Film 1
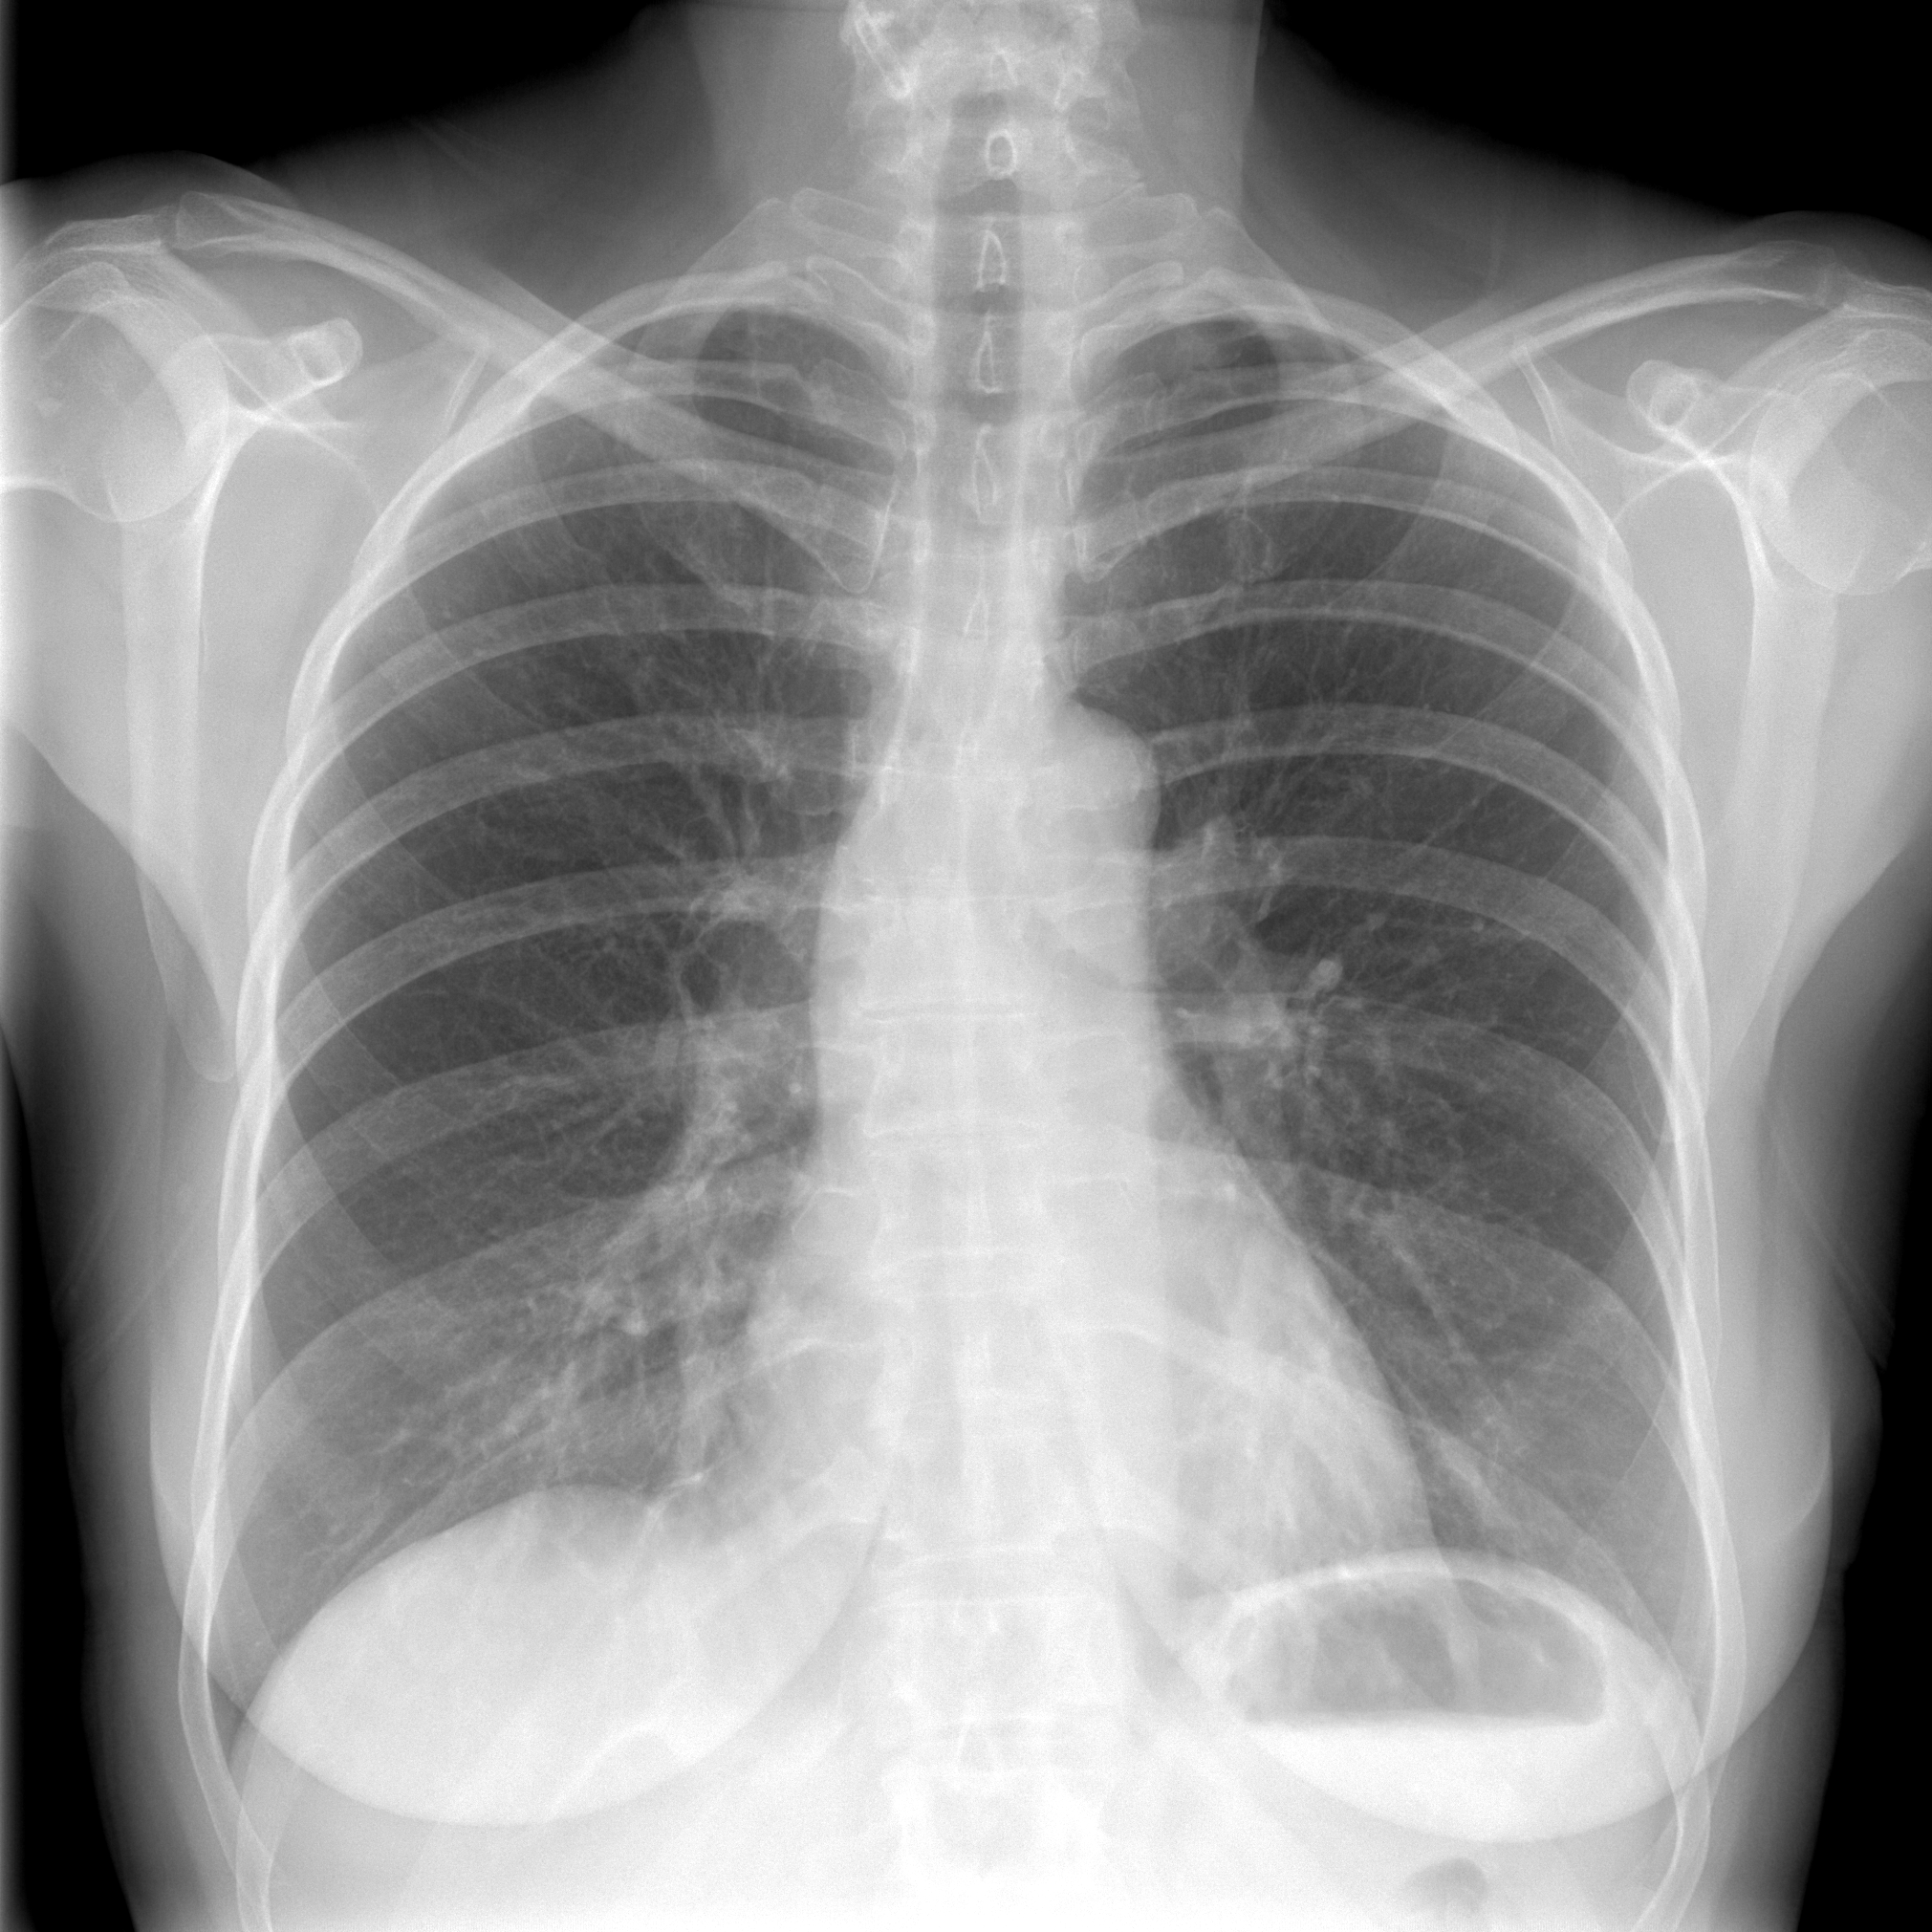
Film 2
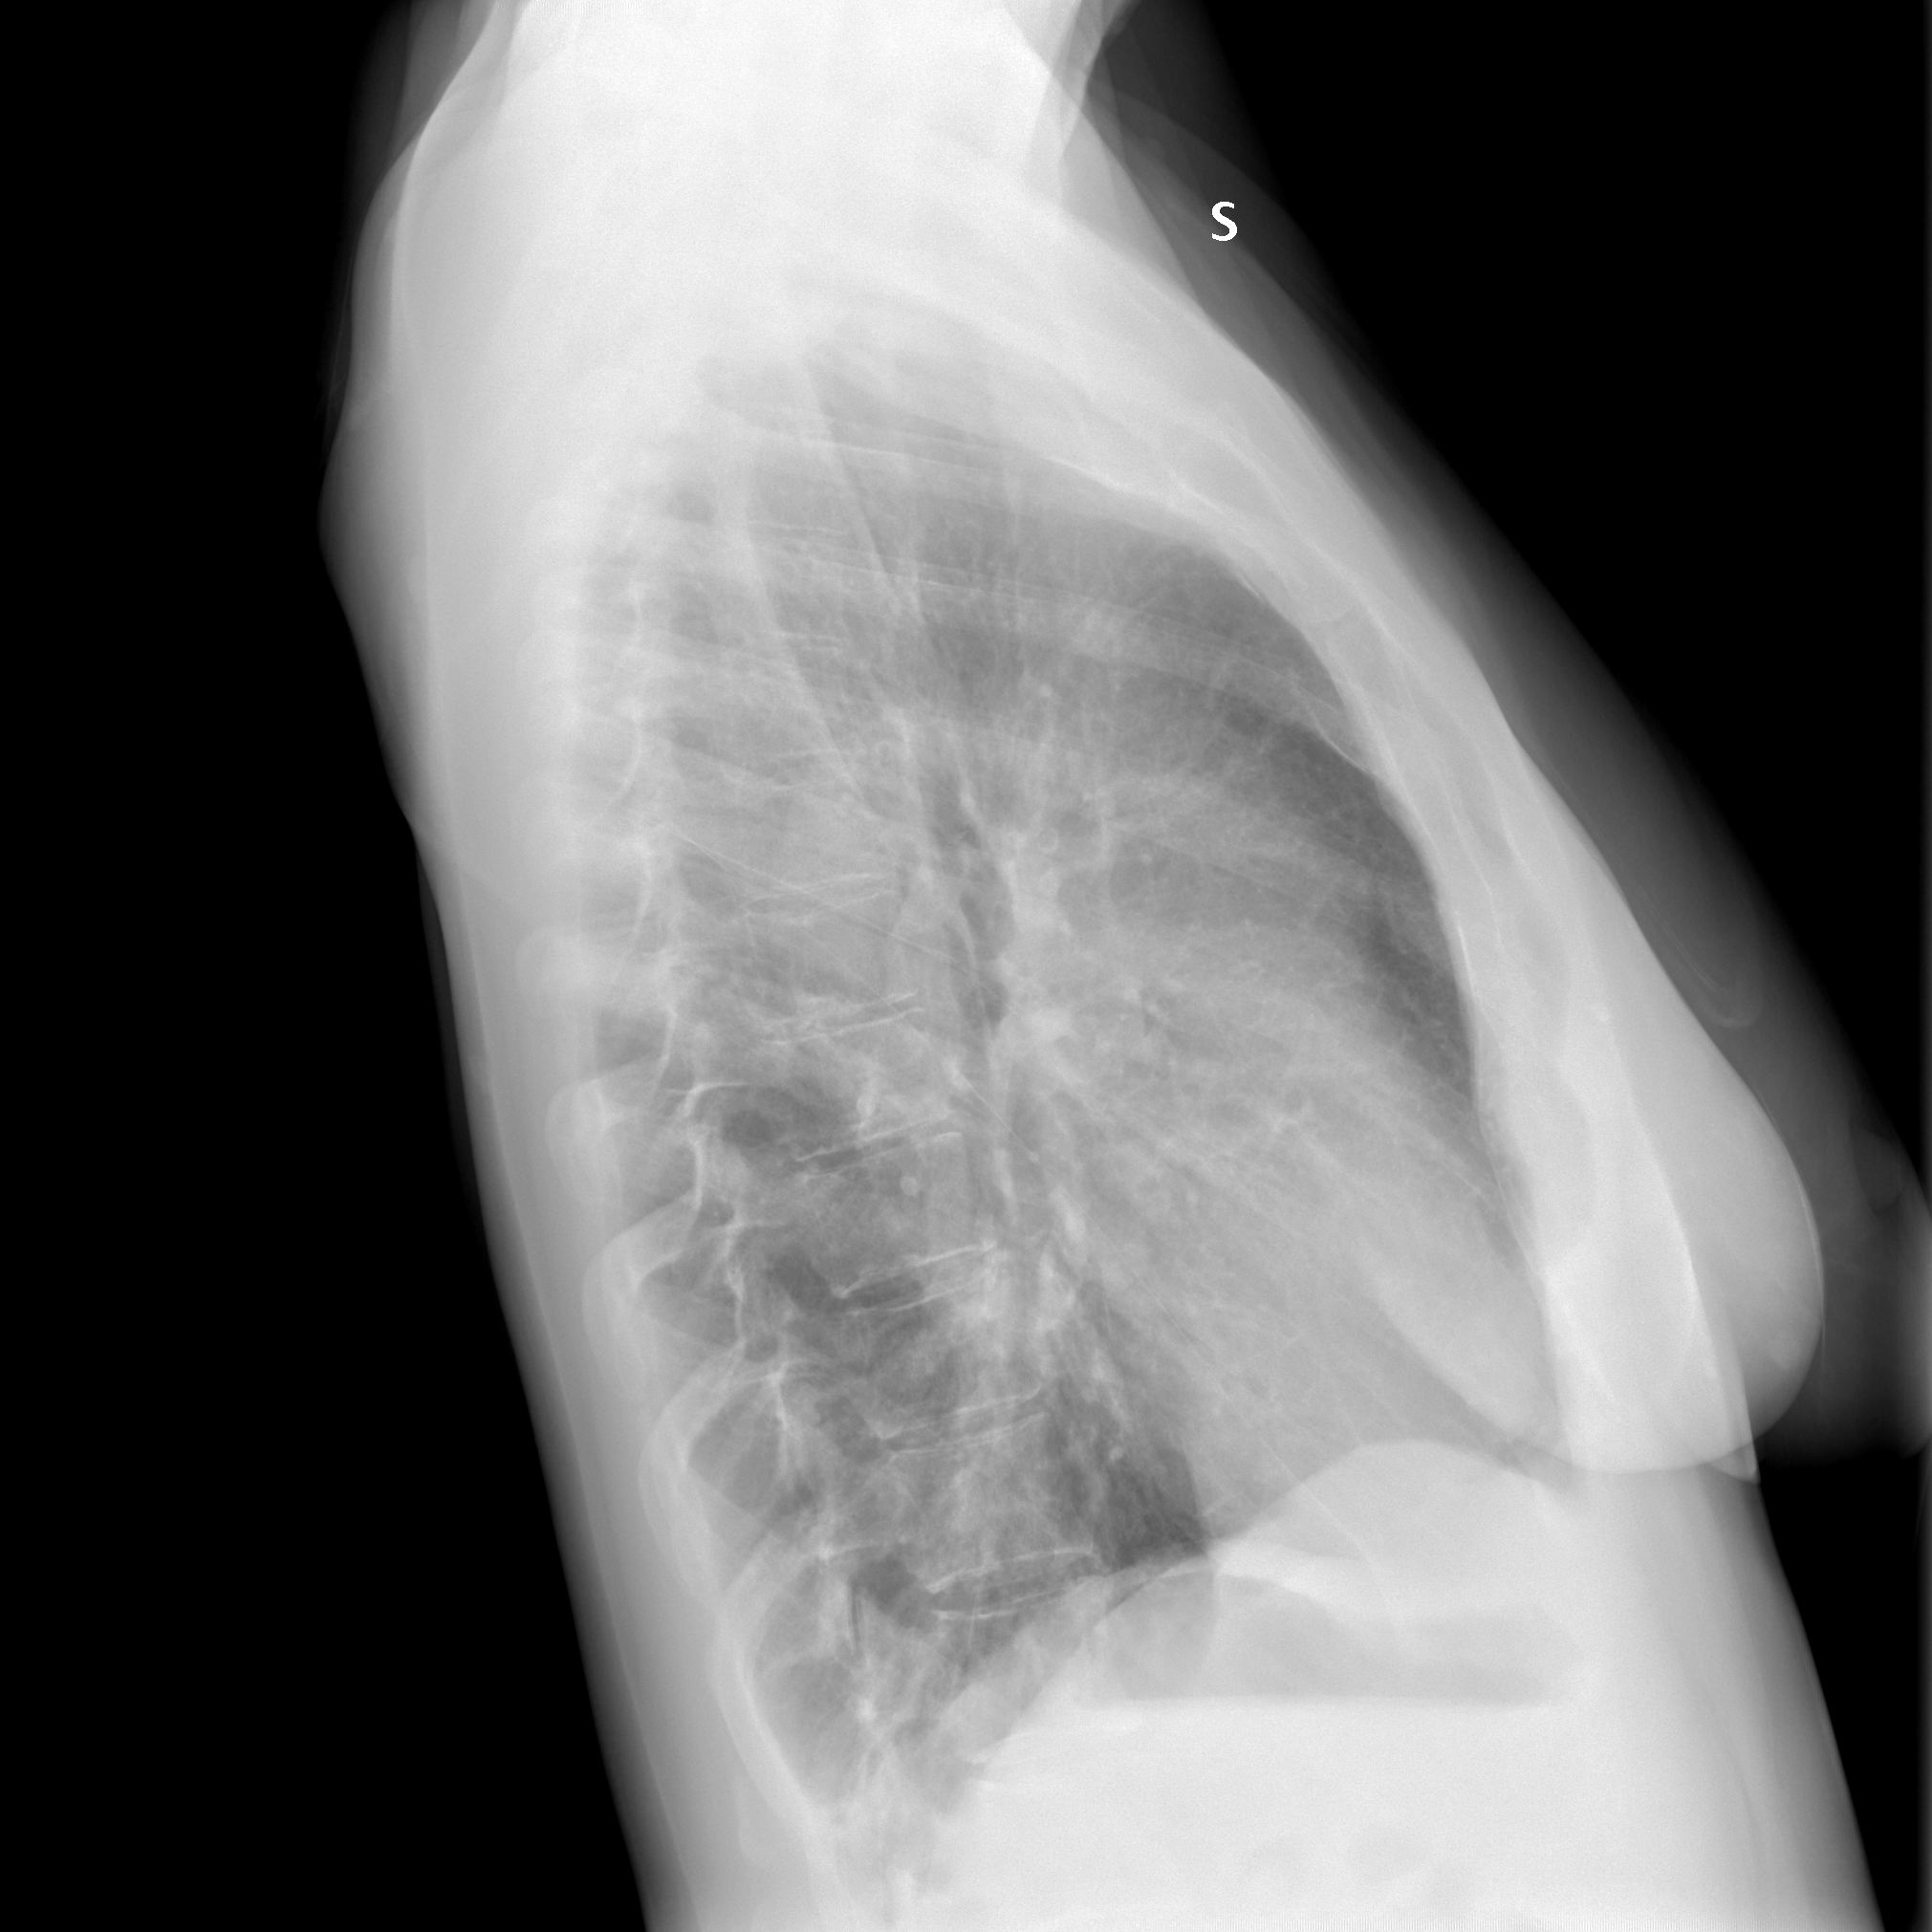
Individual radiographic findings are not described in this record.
Examination: chest radiography. Views: PA (Film 1), lateral (Film 2).
Laboratory testing of a nasopharyngeal swab was negative for SARS-CoV-2.
The examination was classed as showing no apparent lung pathology.